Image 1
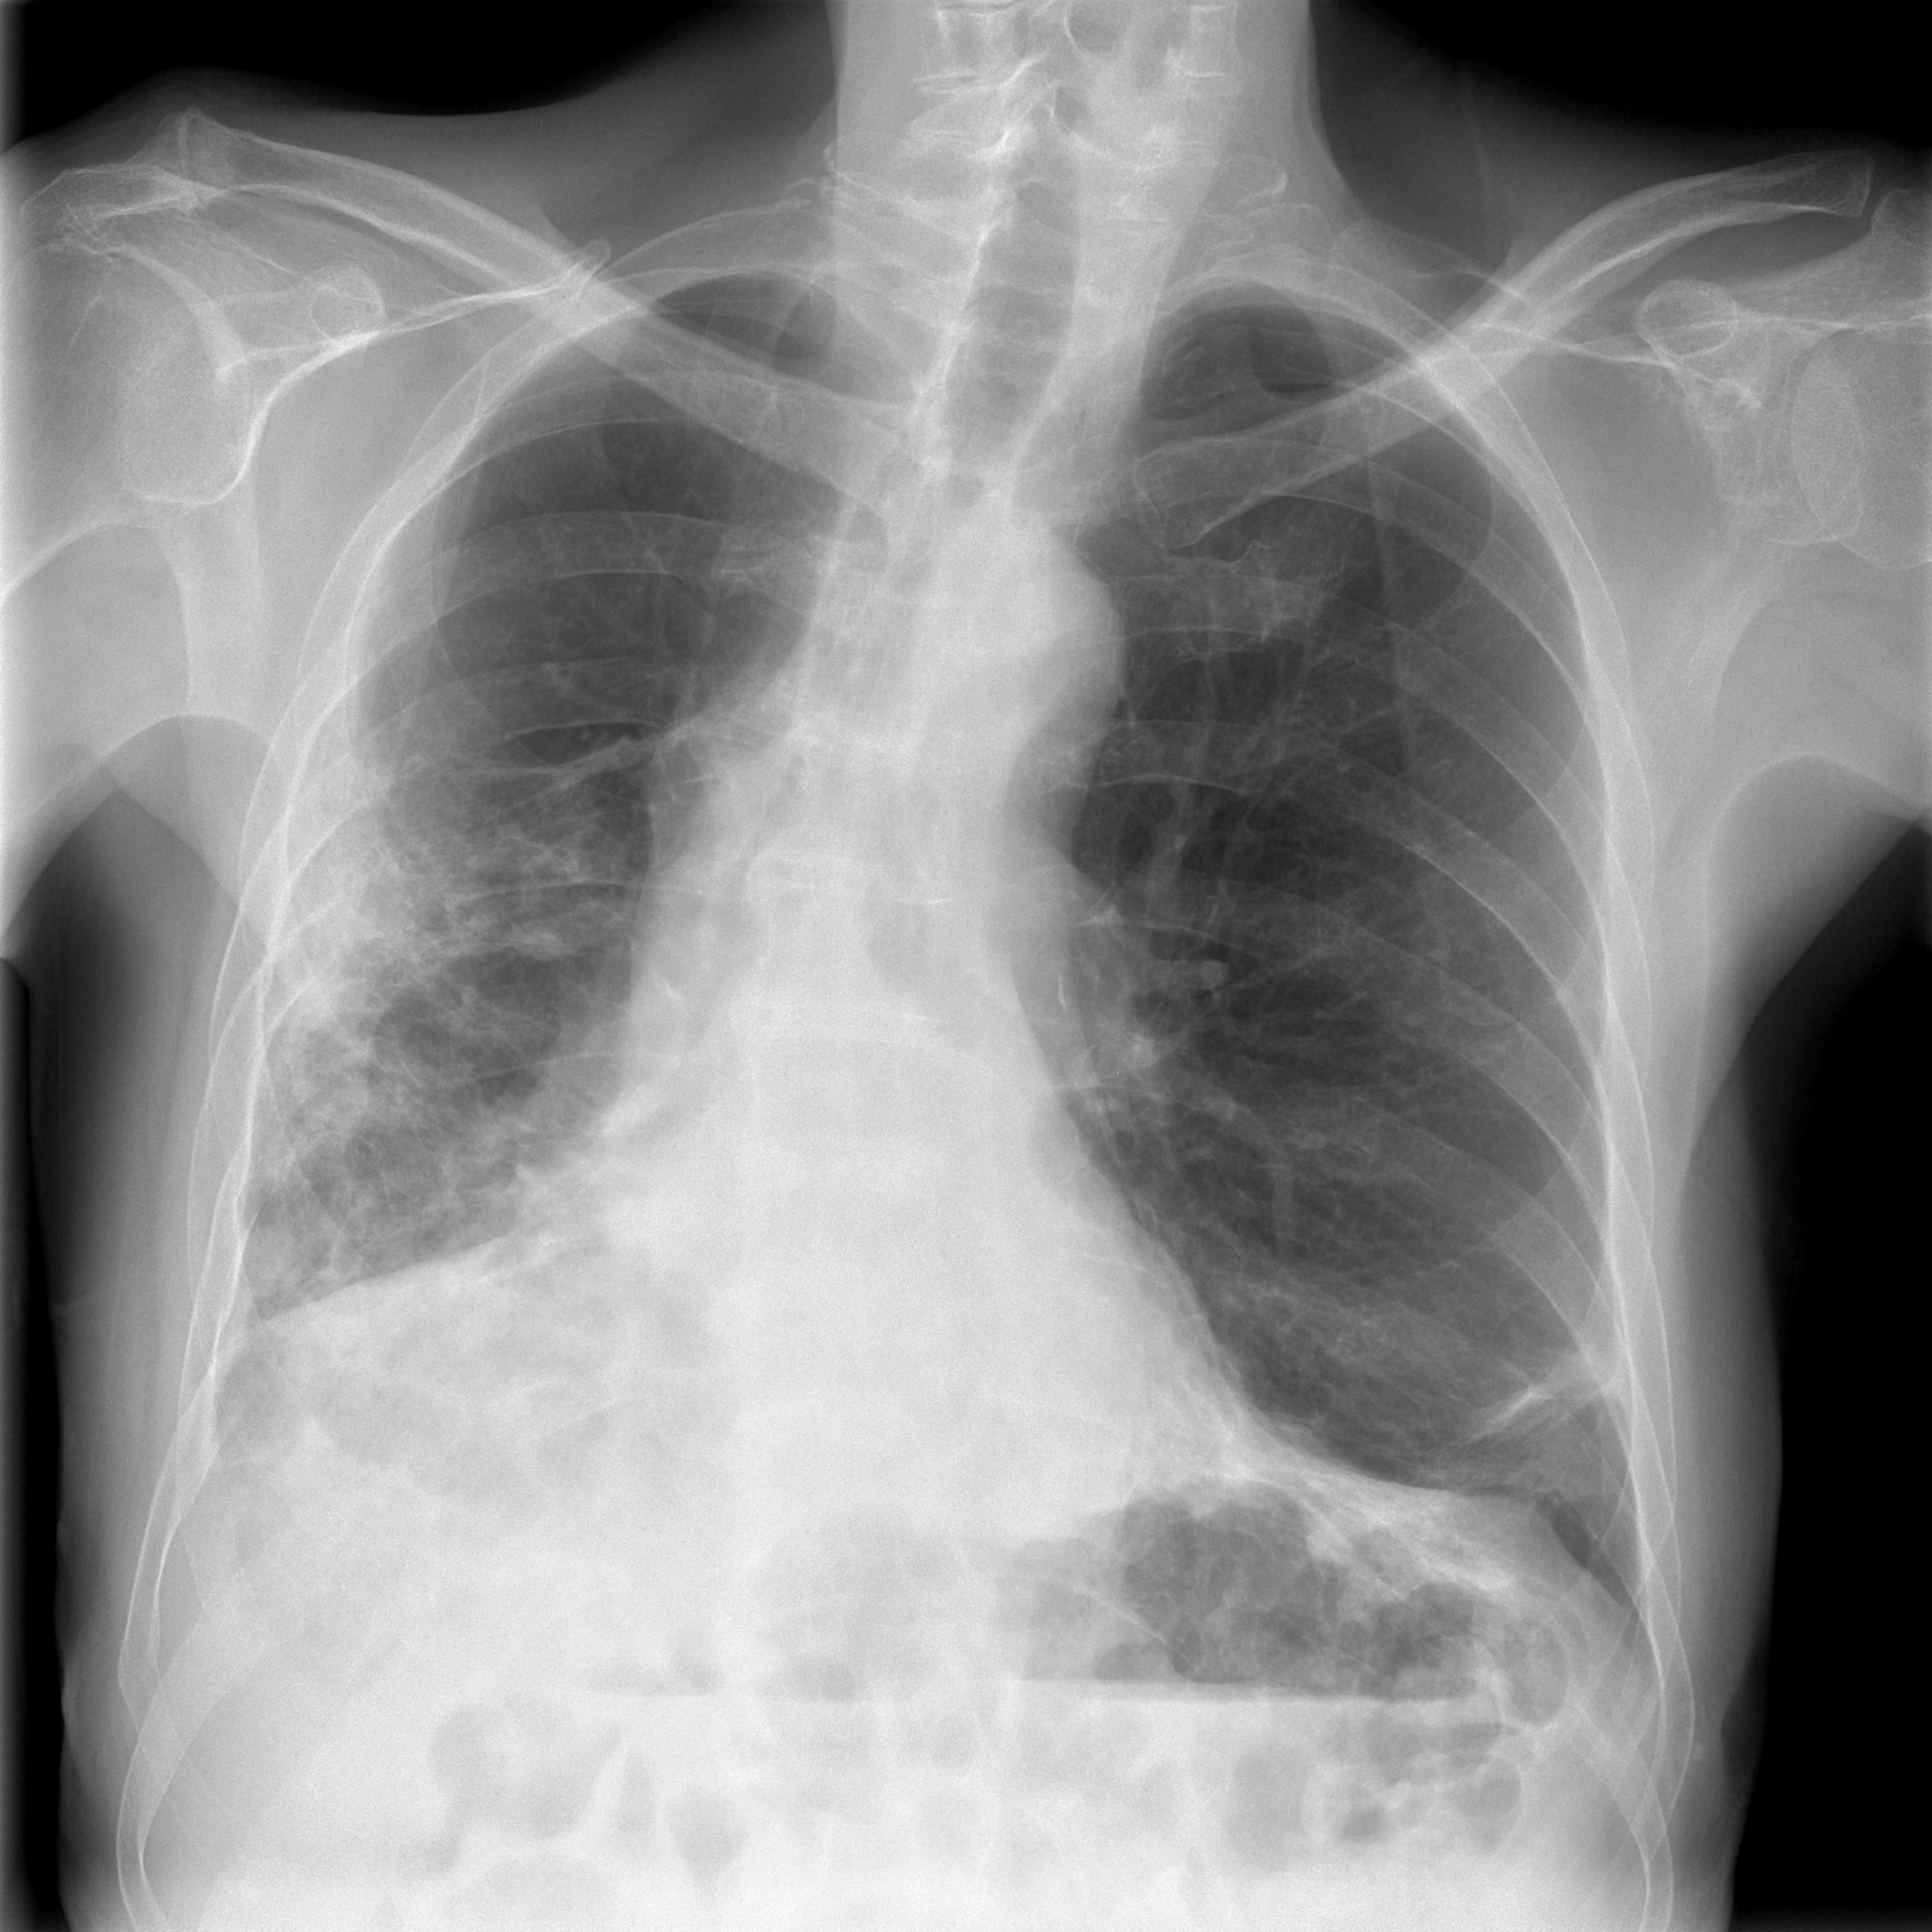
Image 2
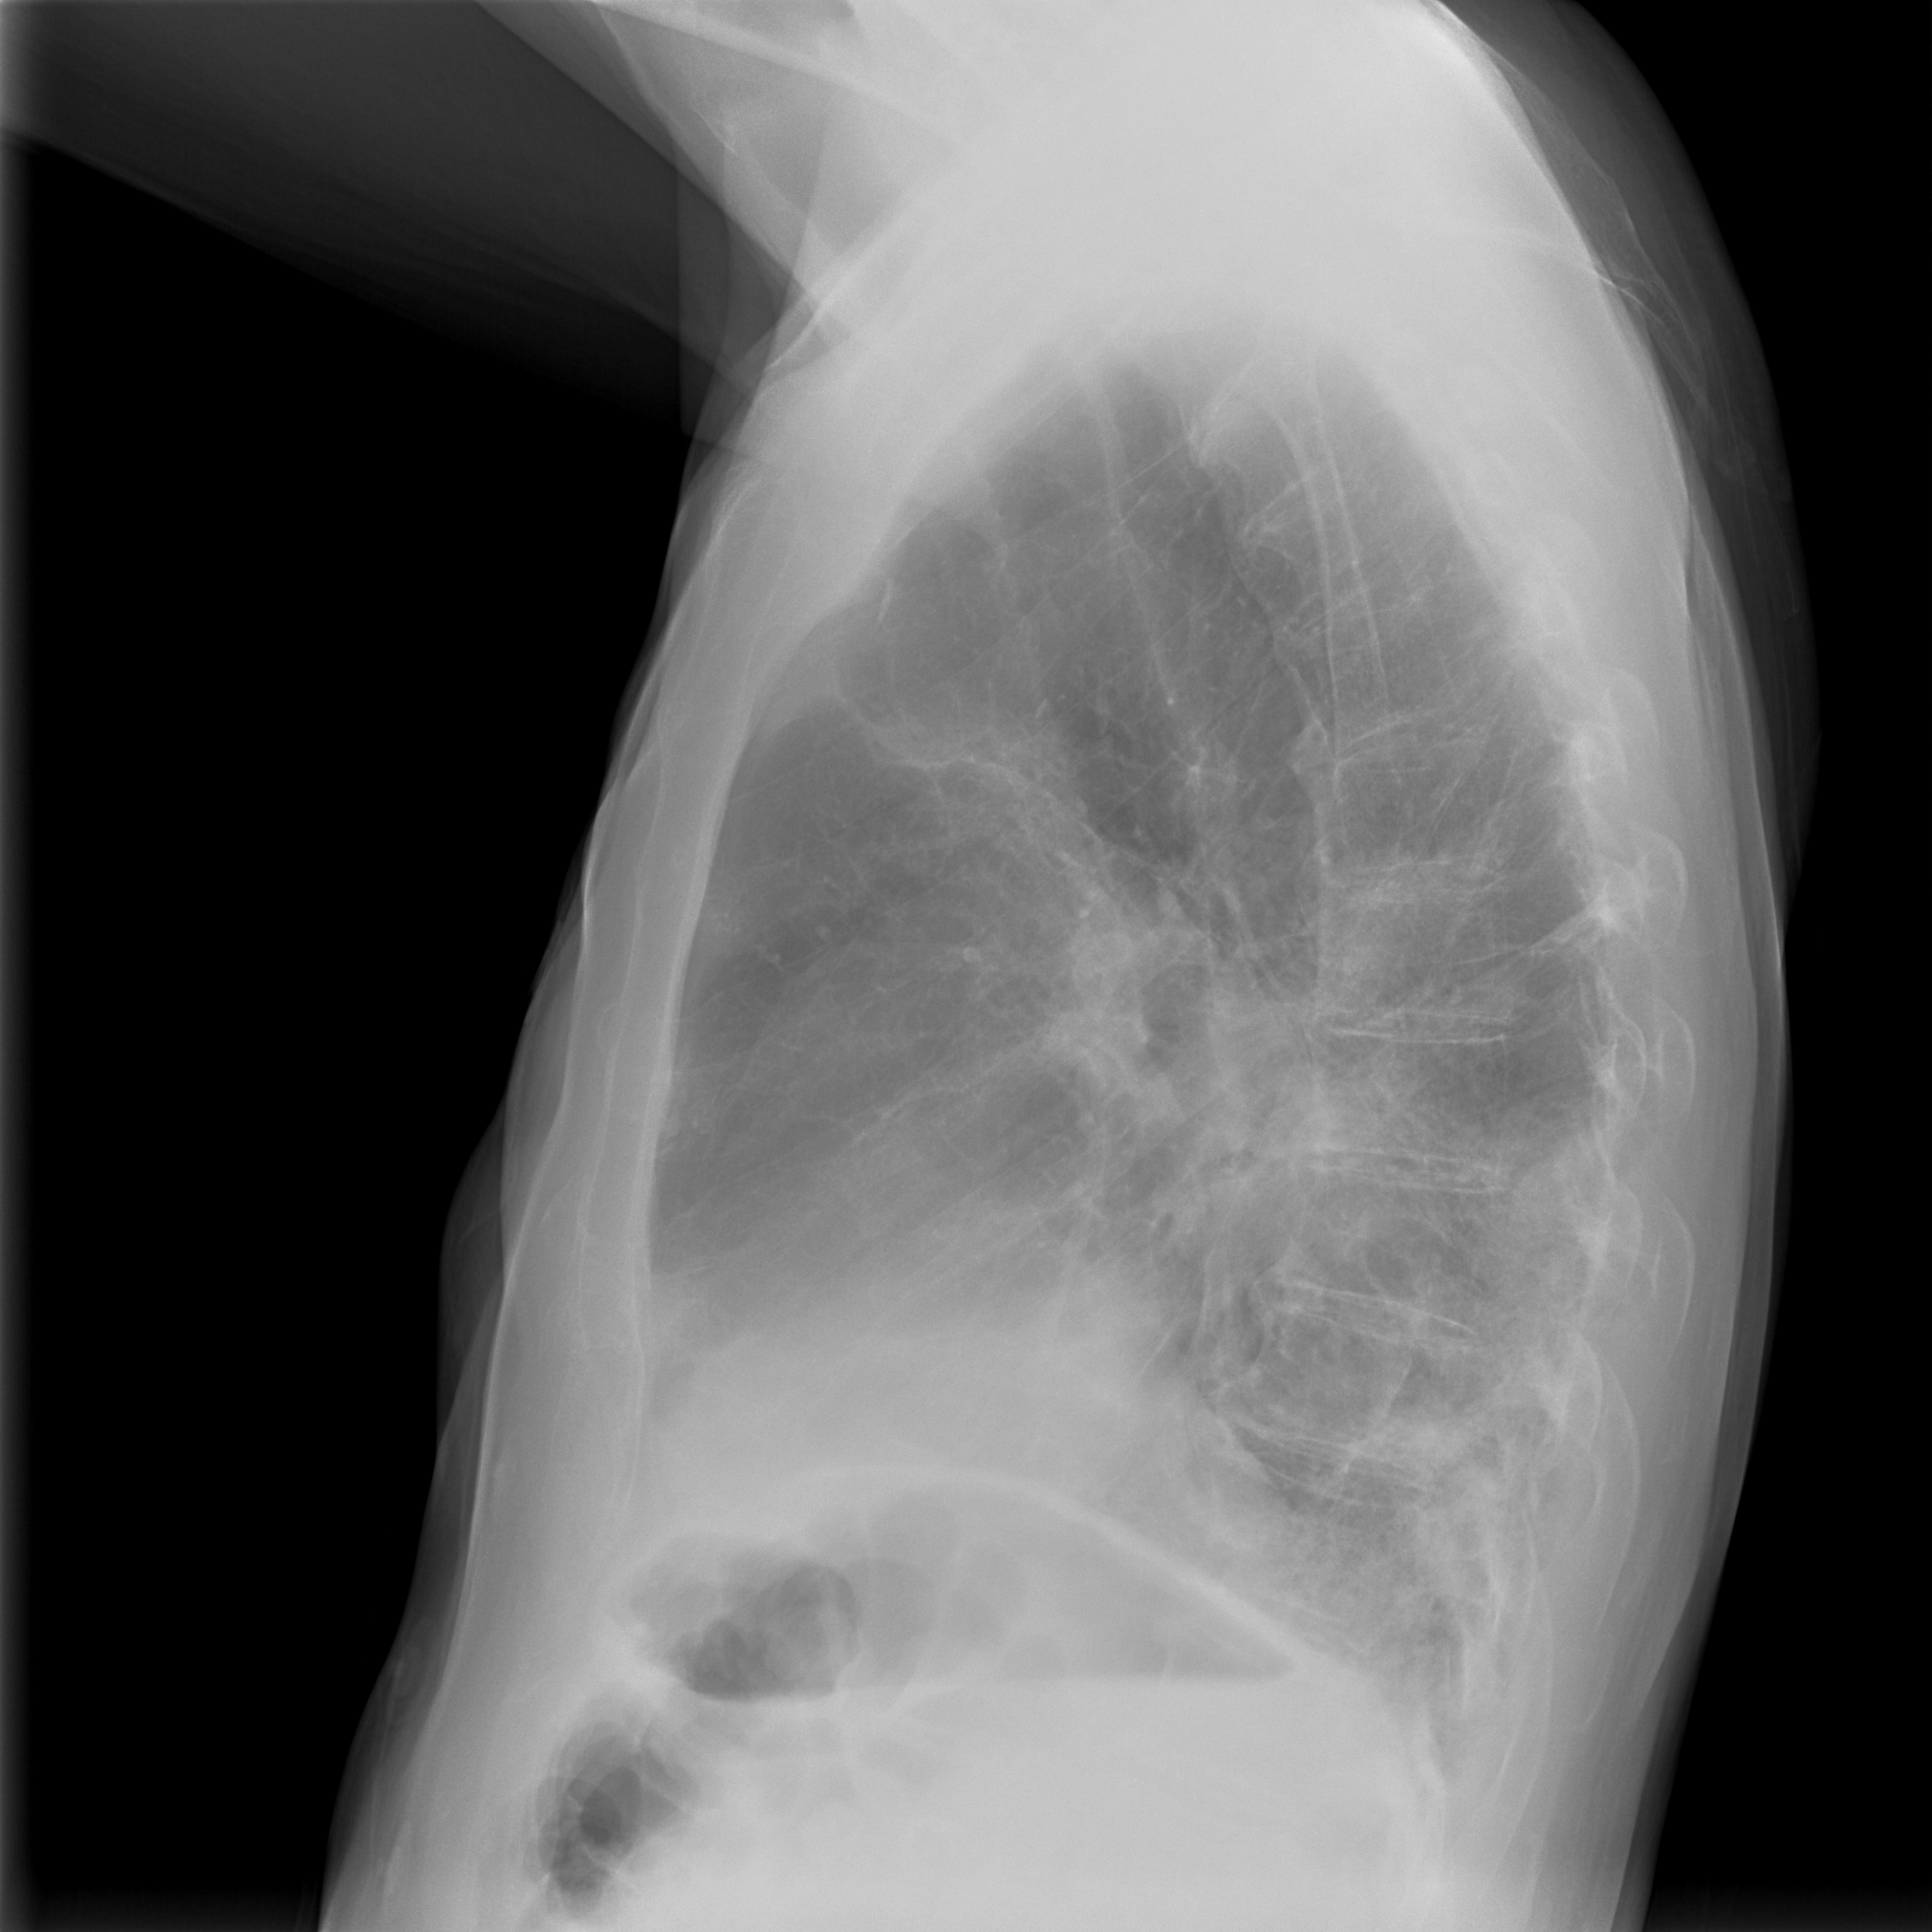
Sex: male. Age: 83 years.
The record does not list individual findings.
Chest radiographs from one examination: PA (Image 1), lateral (Image 2).
A nasopharyngeal swab confirmed SARS-CoV-2 infection in this patient.
An abnormal finding was recorded.